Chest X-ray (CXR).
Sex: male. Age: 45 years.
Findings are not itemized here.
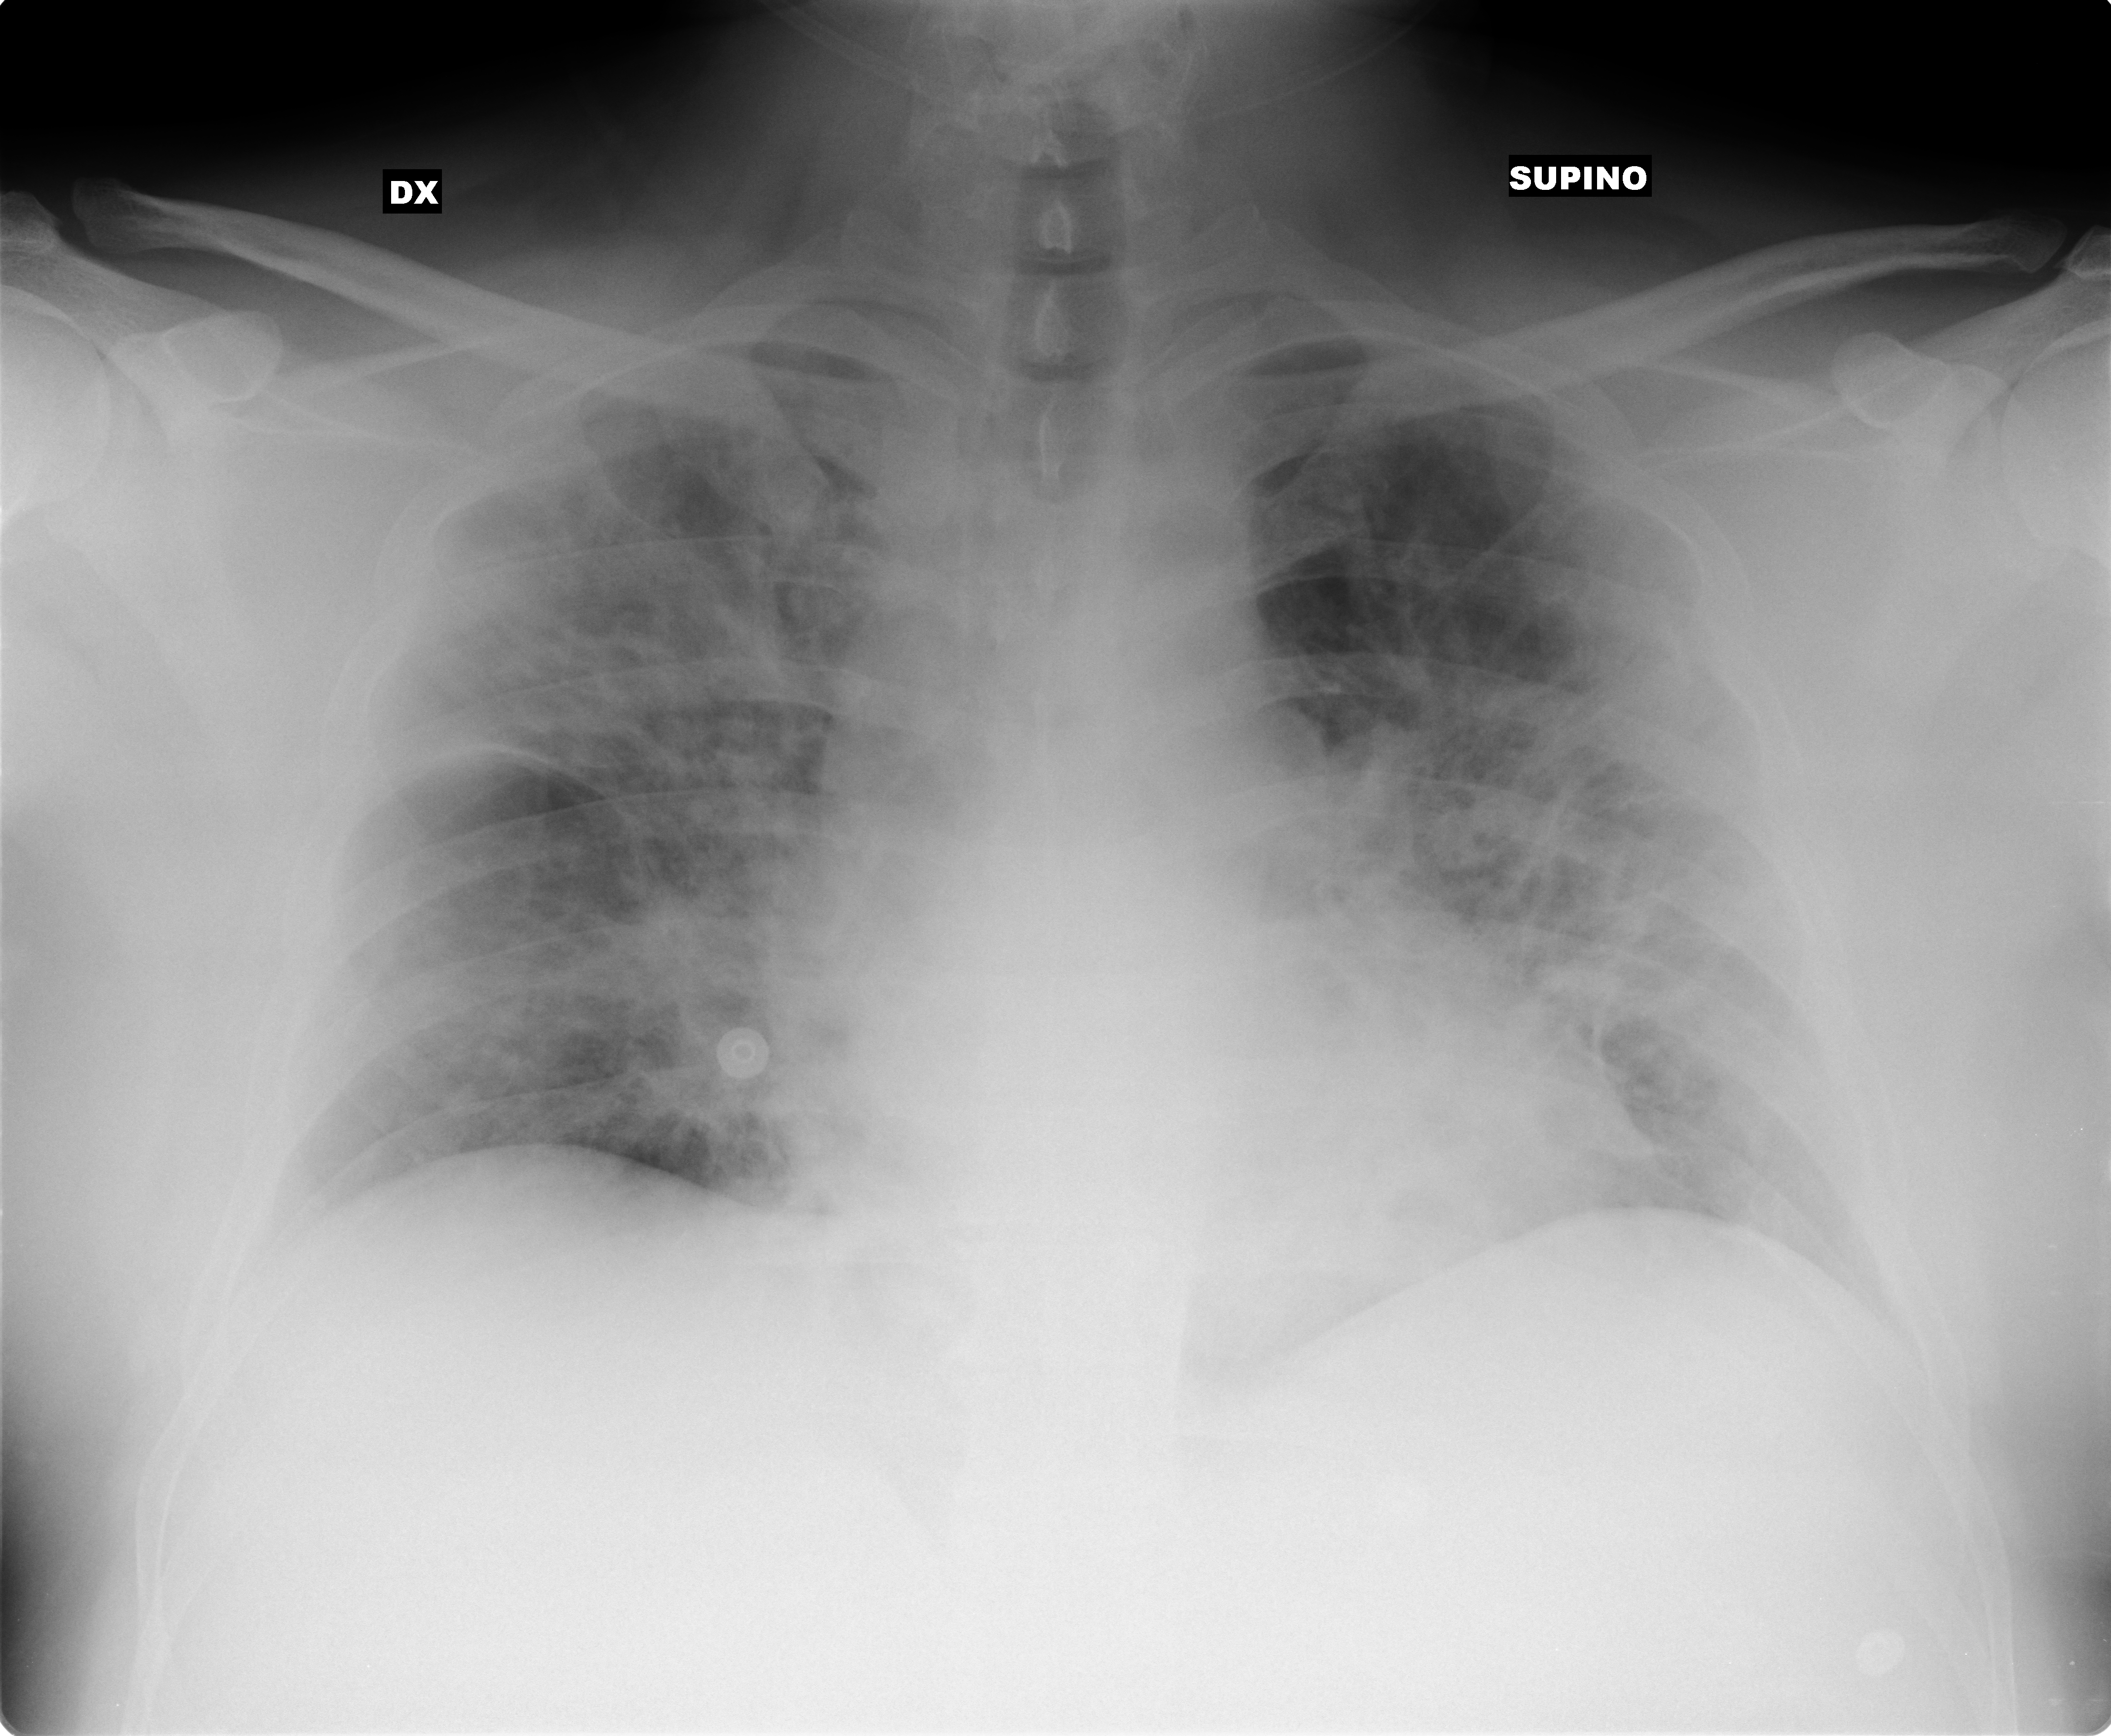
The nasopharyngeal swab was positive for SARS-CoV-2.
Radiologists classed the examination as showing a radiological finding.